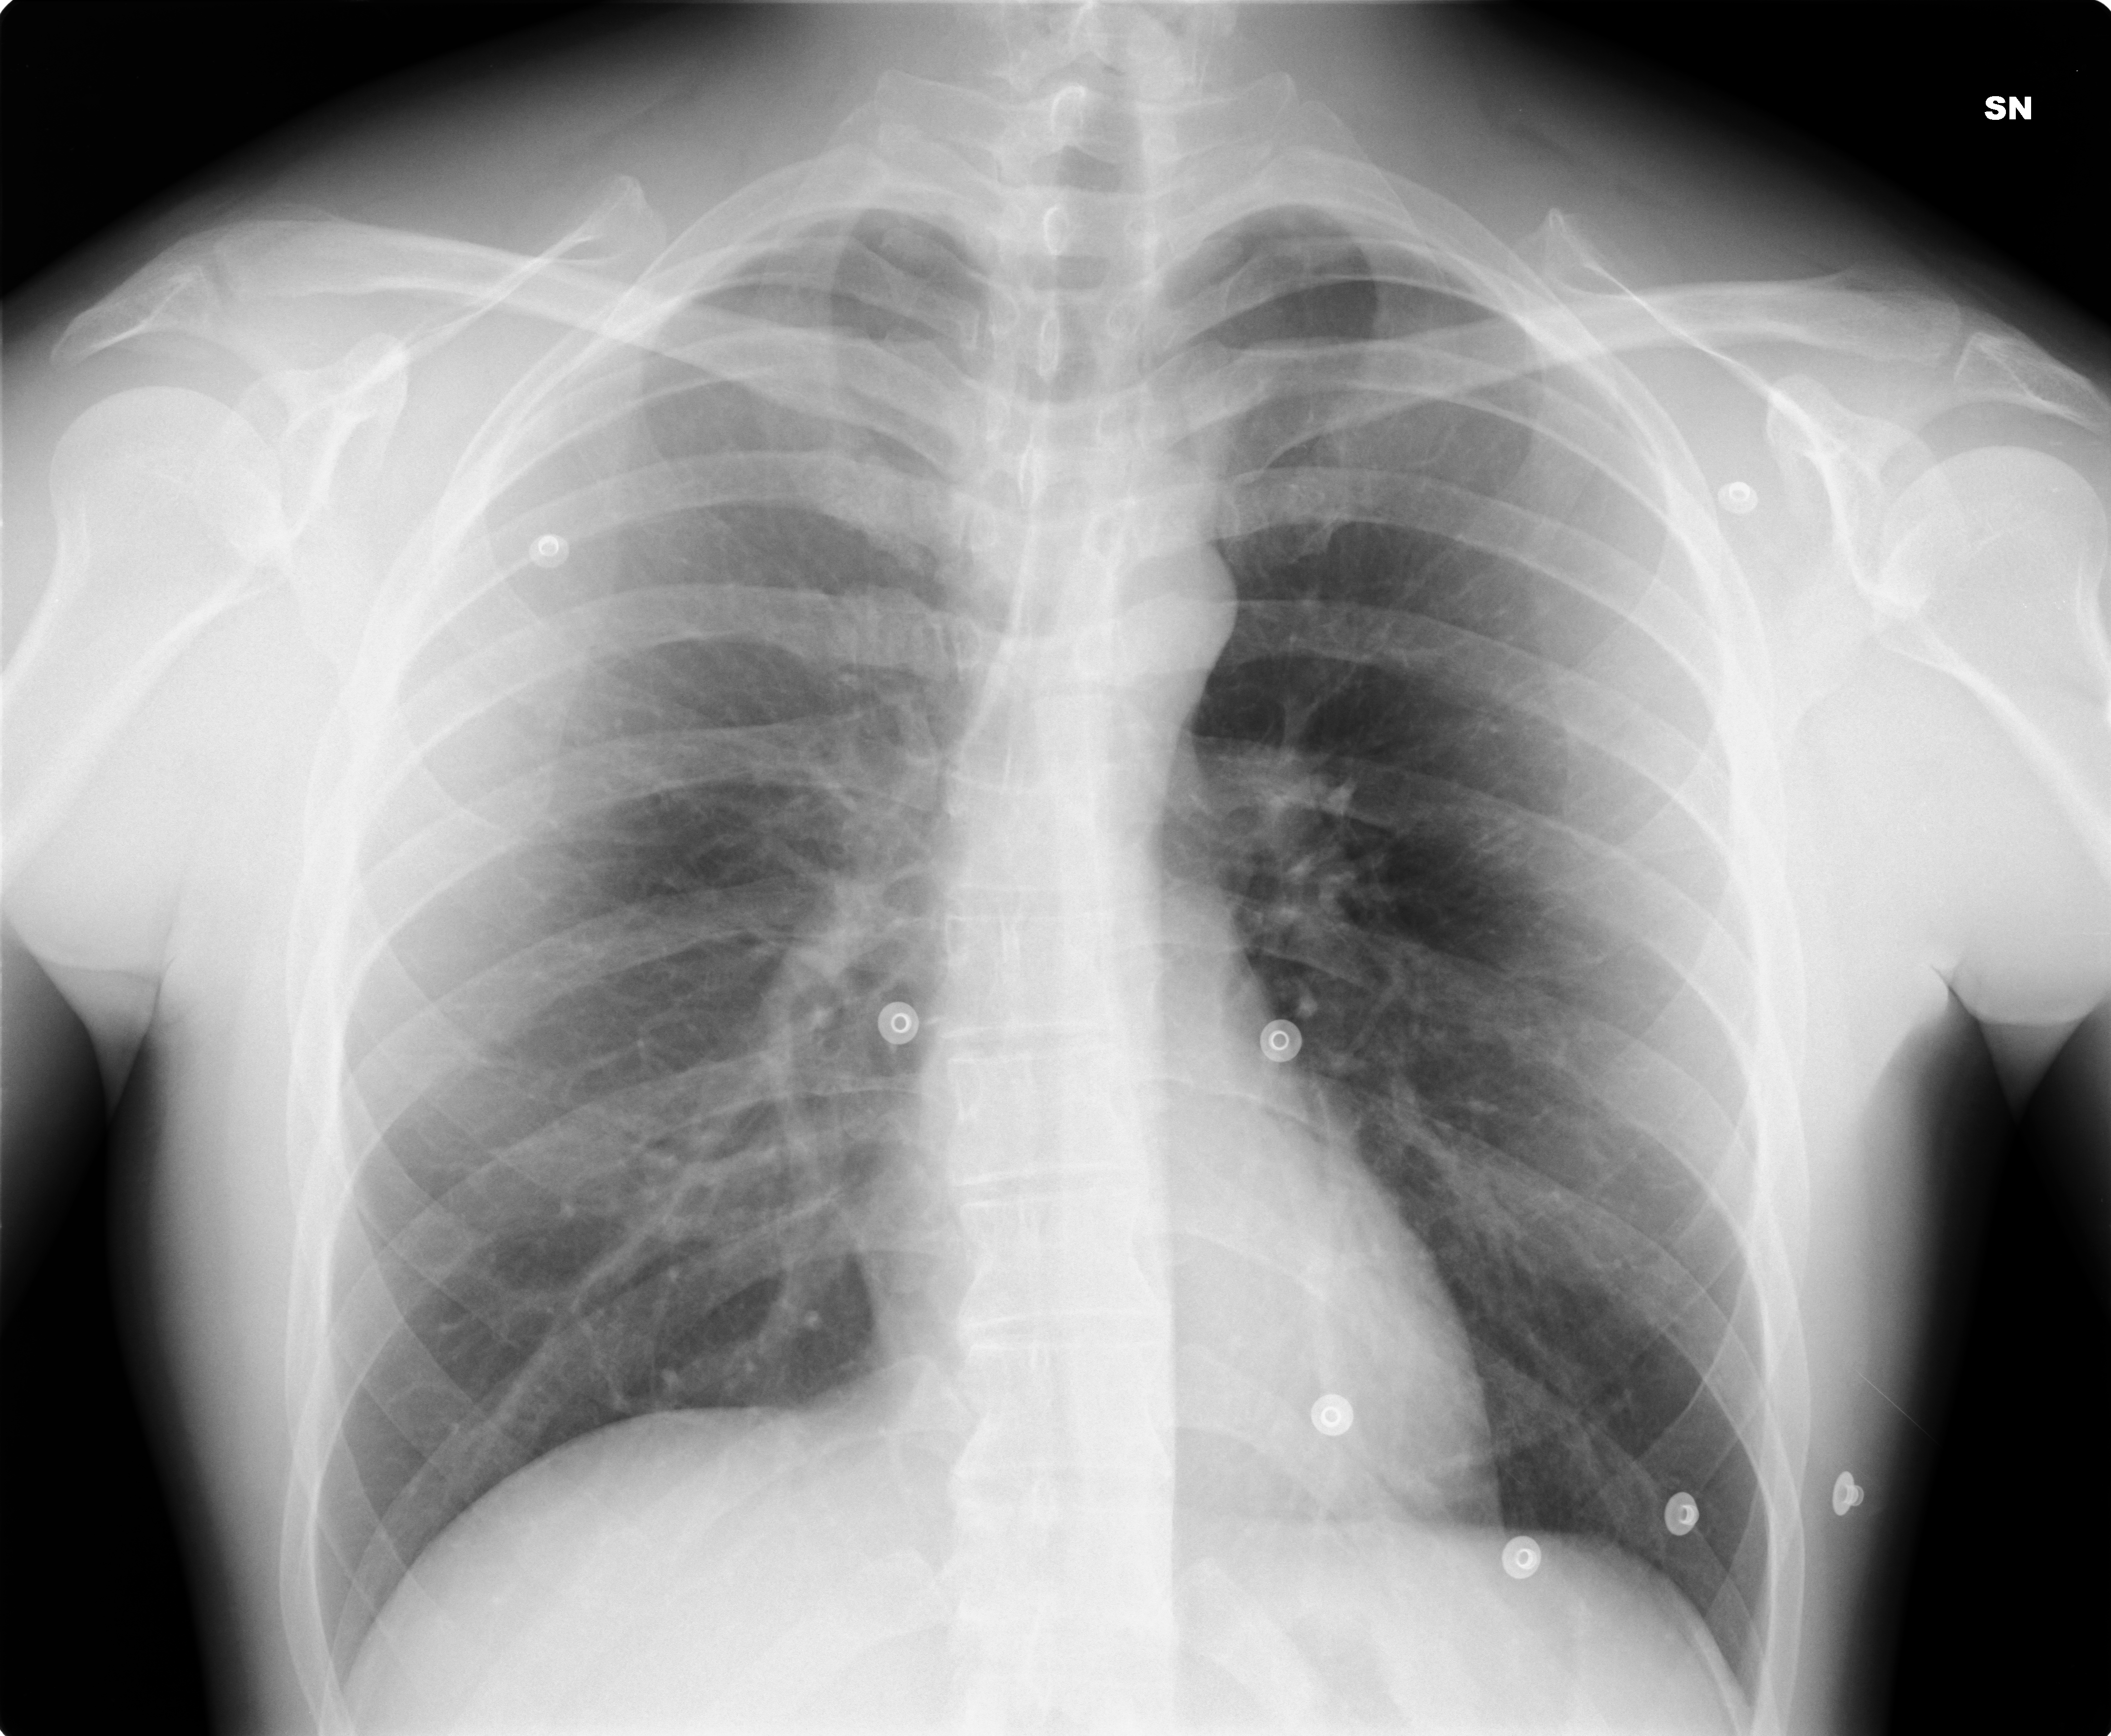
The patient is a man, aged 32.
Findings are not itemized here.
Radiograph of the thorax.
Review by radiologists found no apparent lung pathology.
A nasopharyngeal swab did not detect SARS-CoV-2 in this patient.